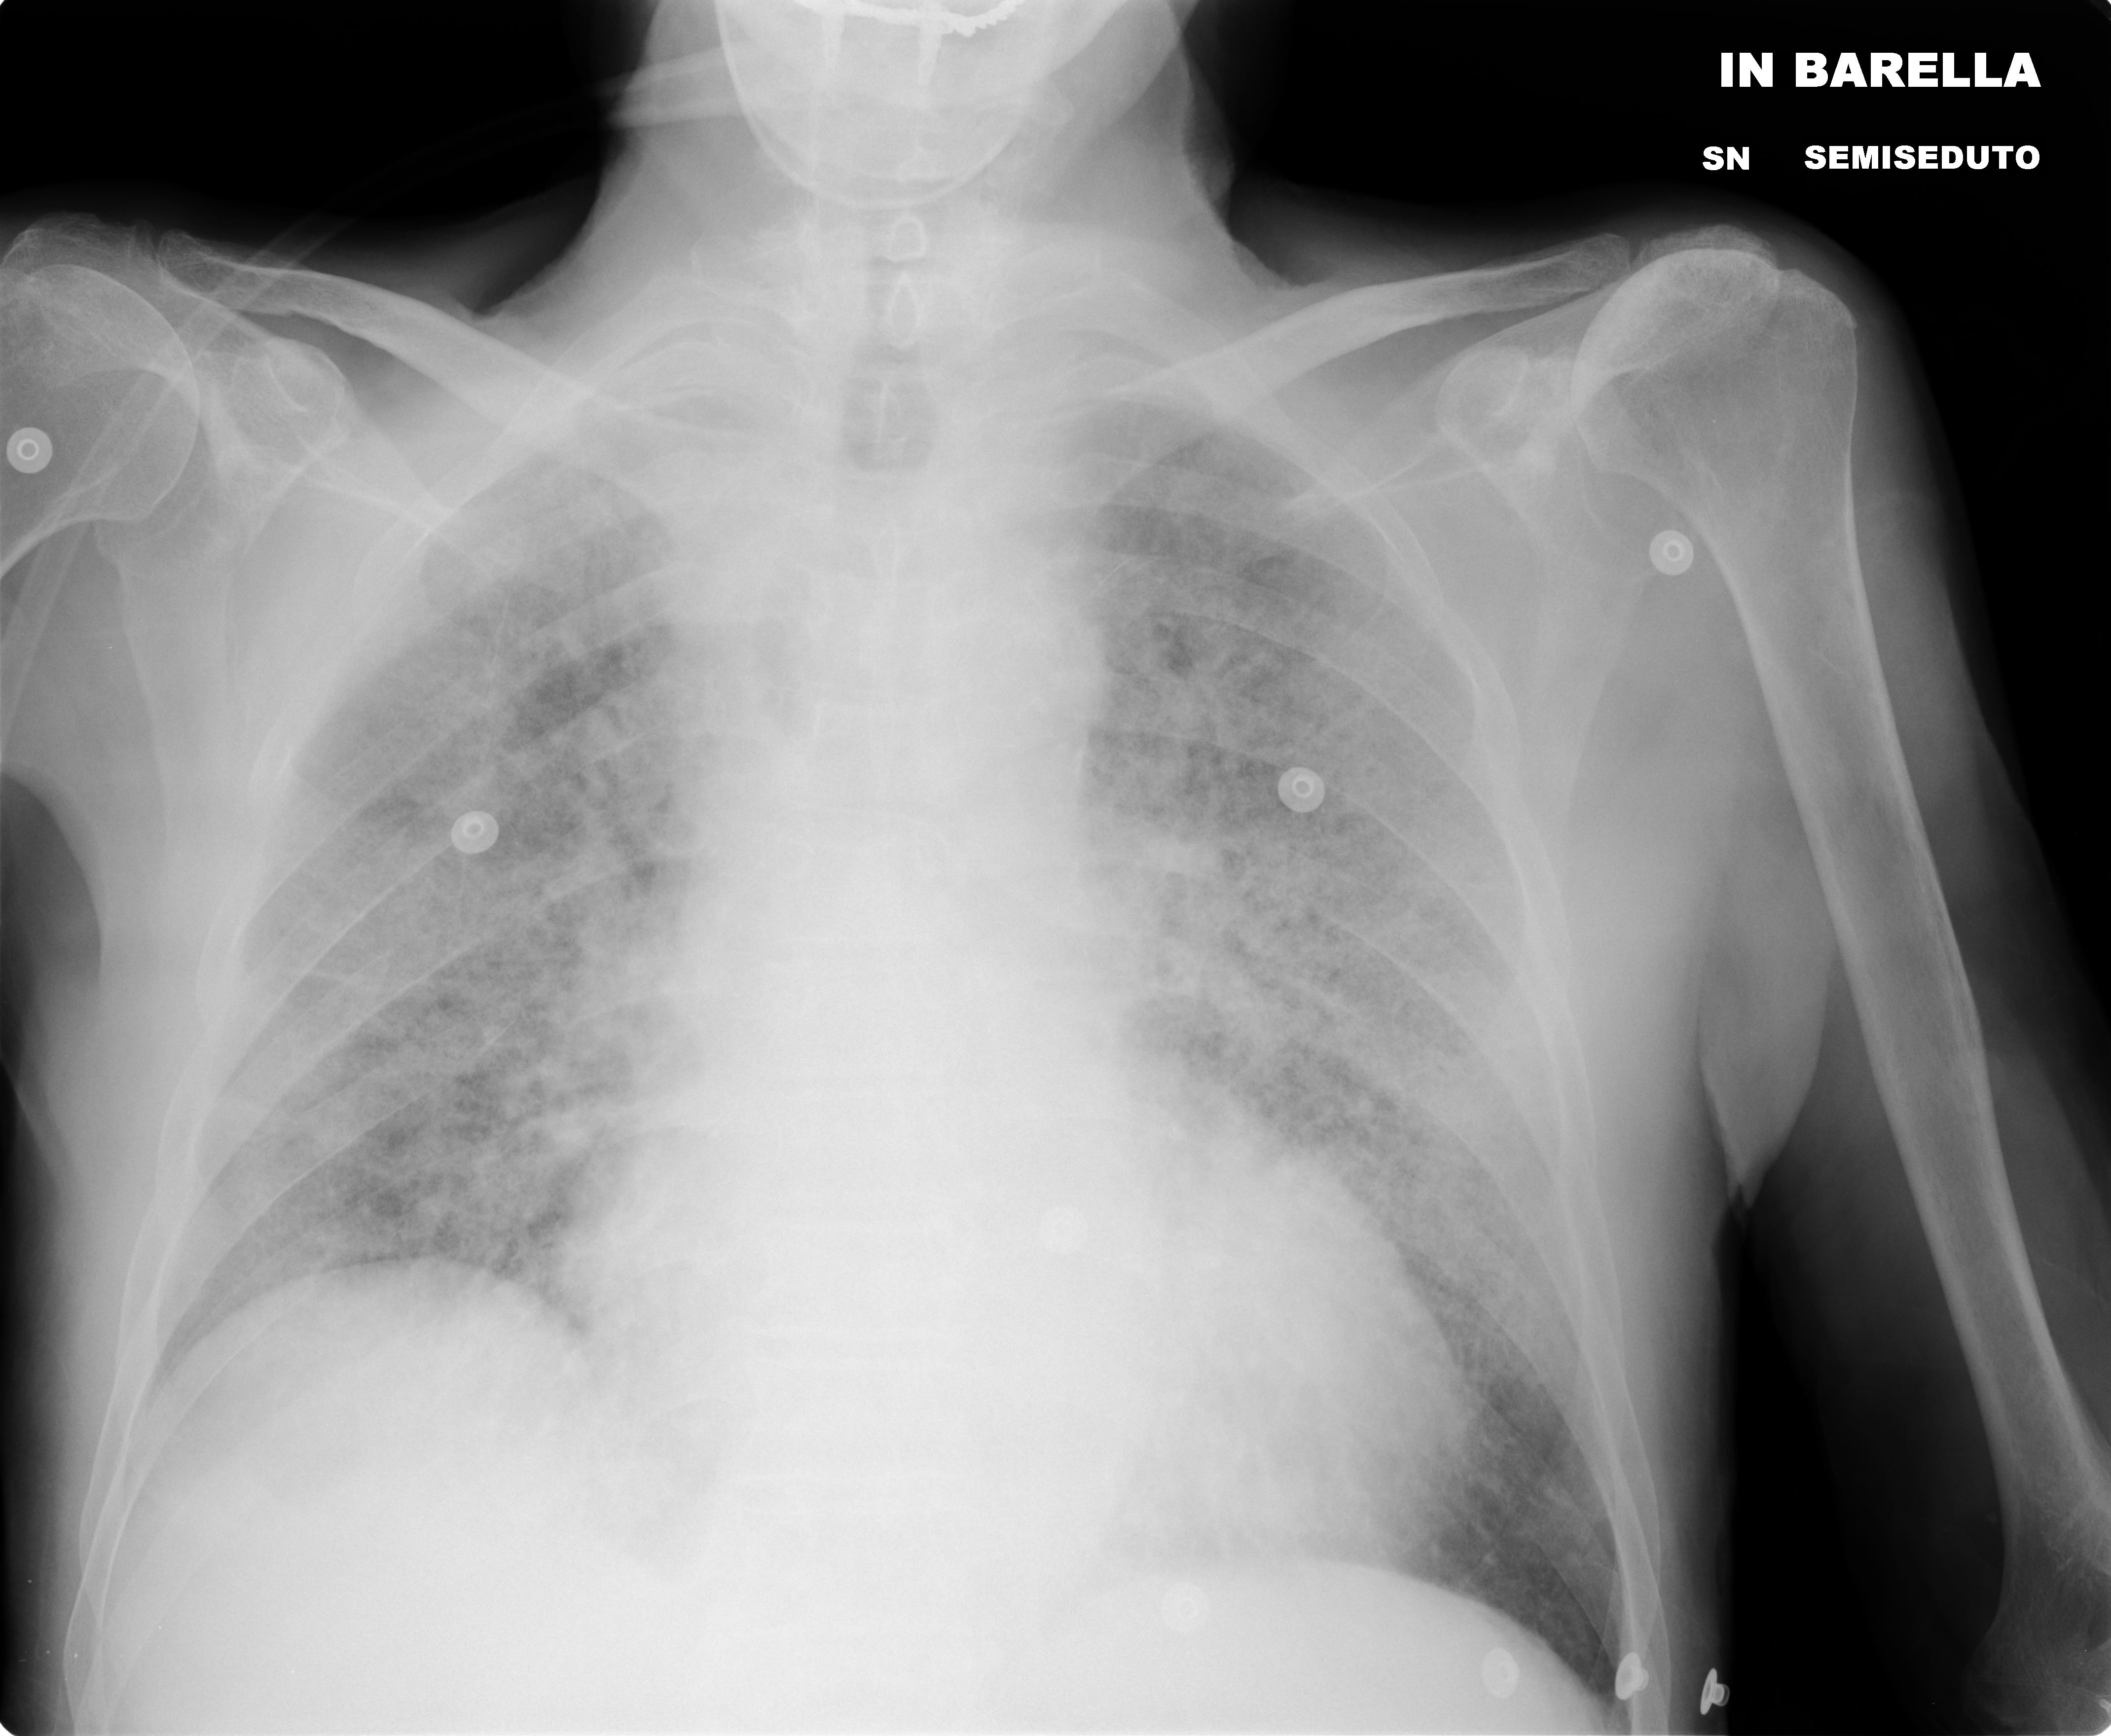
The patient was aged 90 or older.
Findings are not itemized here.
Study: CXR
Patient sex: male
SARS-CoV-2 swab result: positive (virus detected)
Radiologists' label: abnormal (finding recorded)